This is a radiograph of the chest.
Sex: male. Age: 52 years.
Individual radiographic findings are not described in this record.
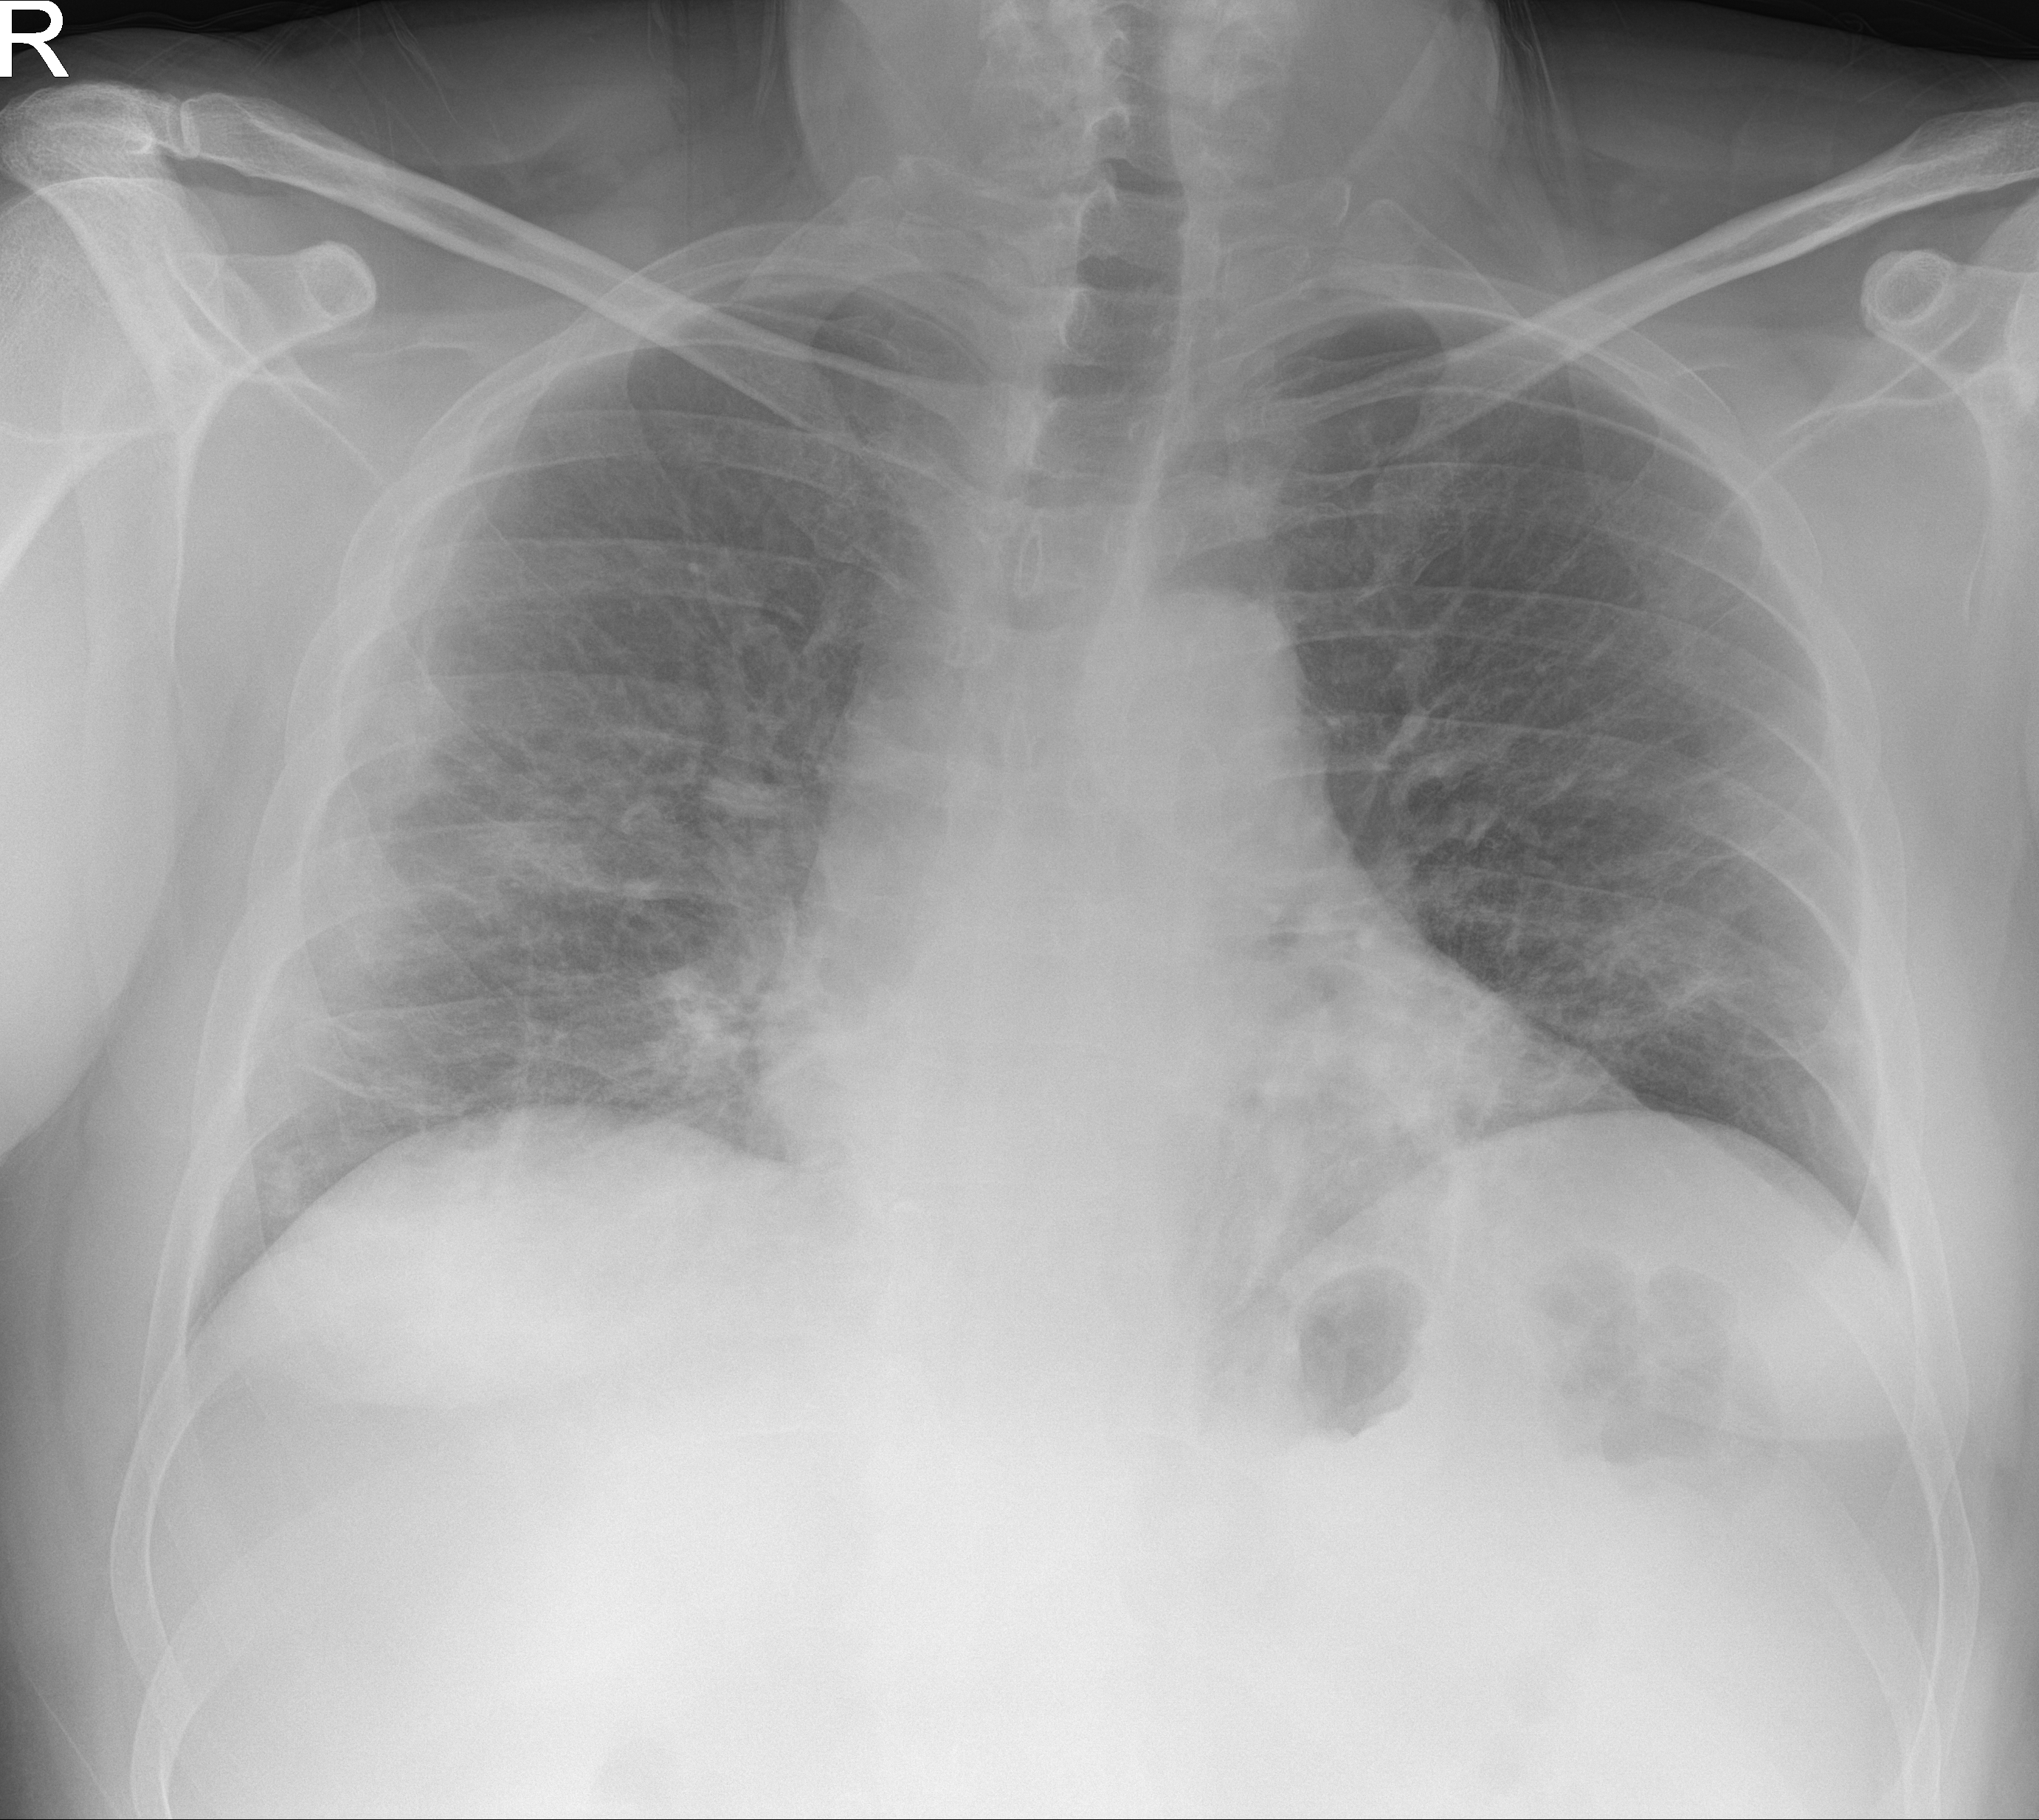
A nasopharyngeal swab confirmed SARS-CoV-2 infection in this patient.